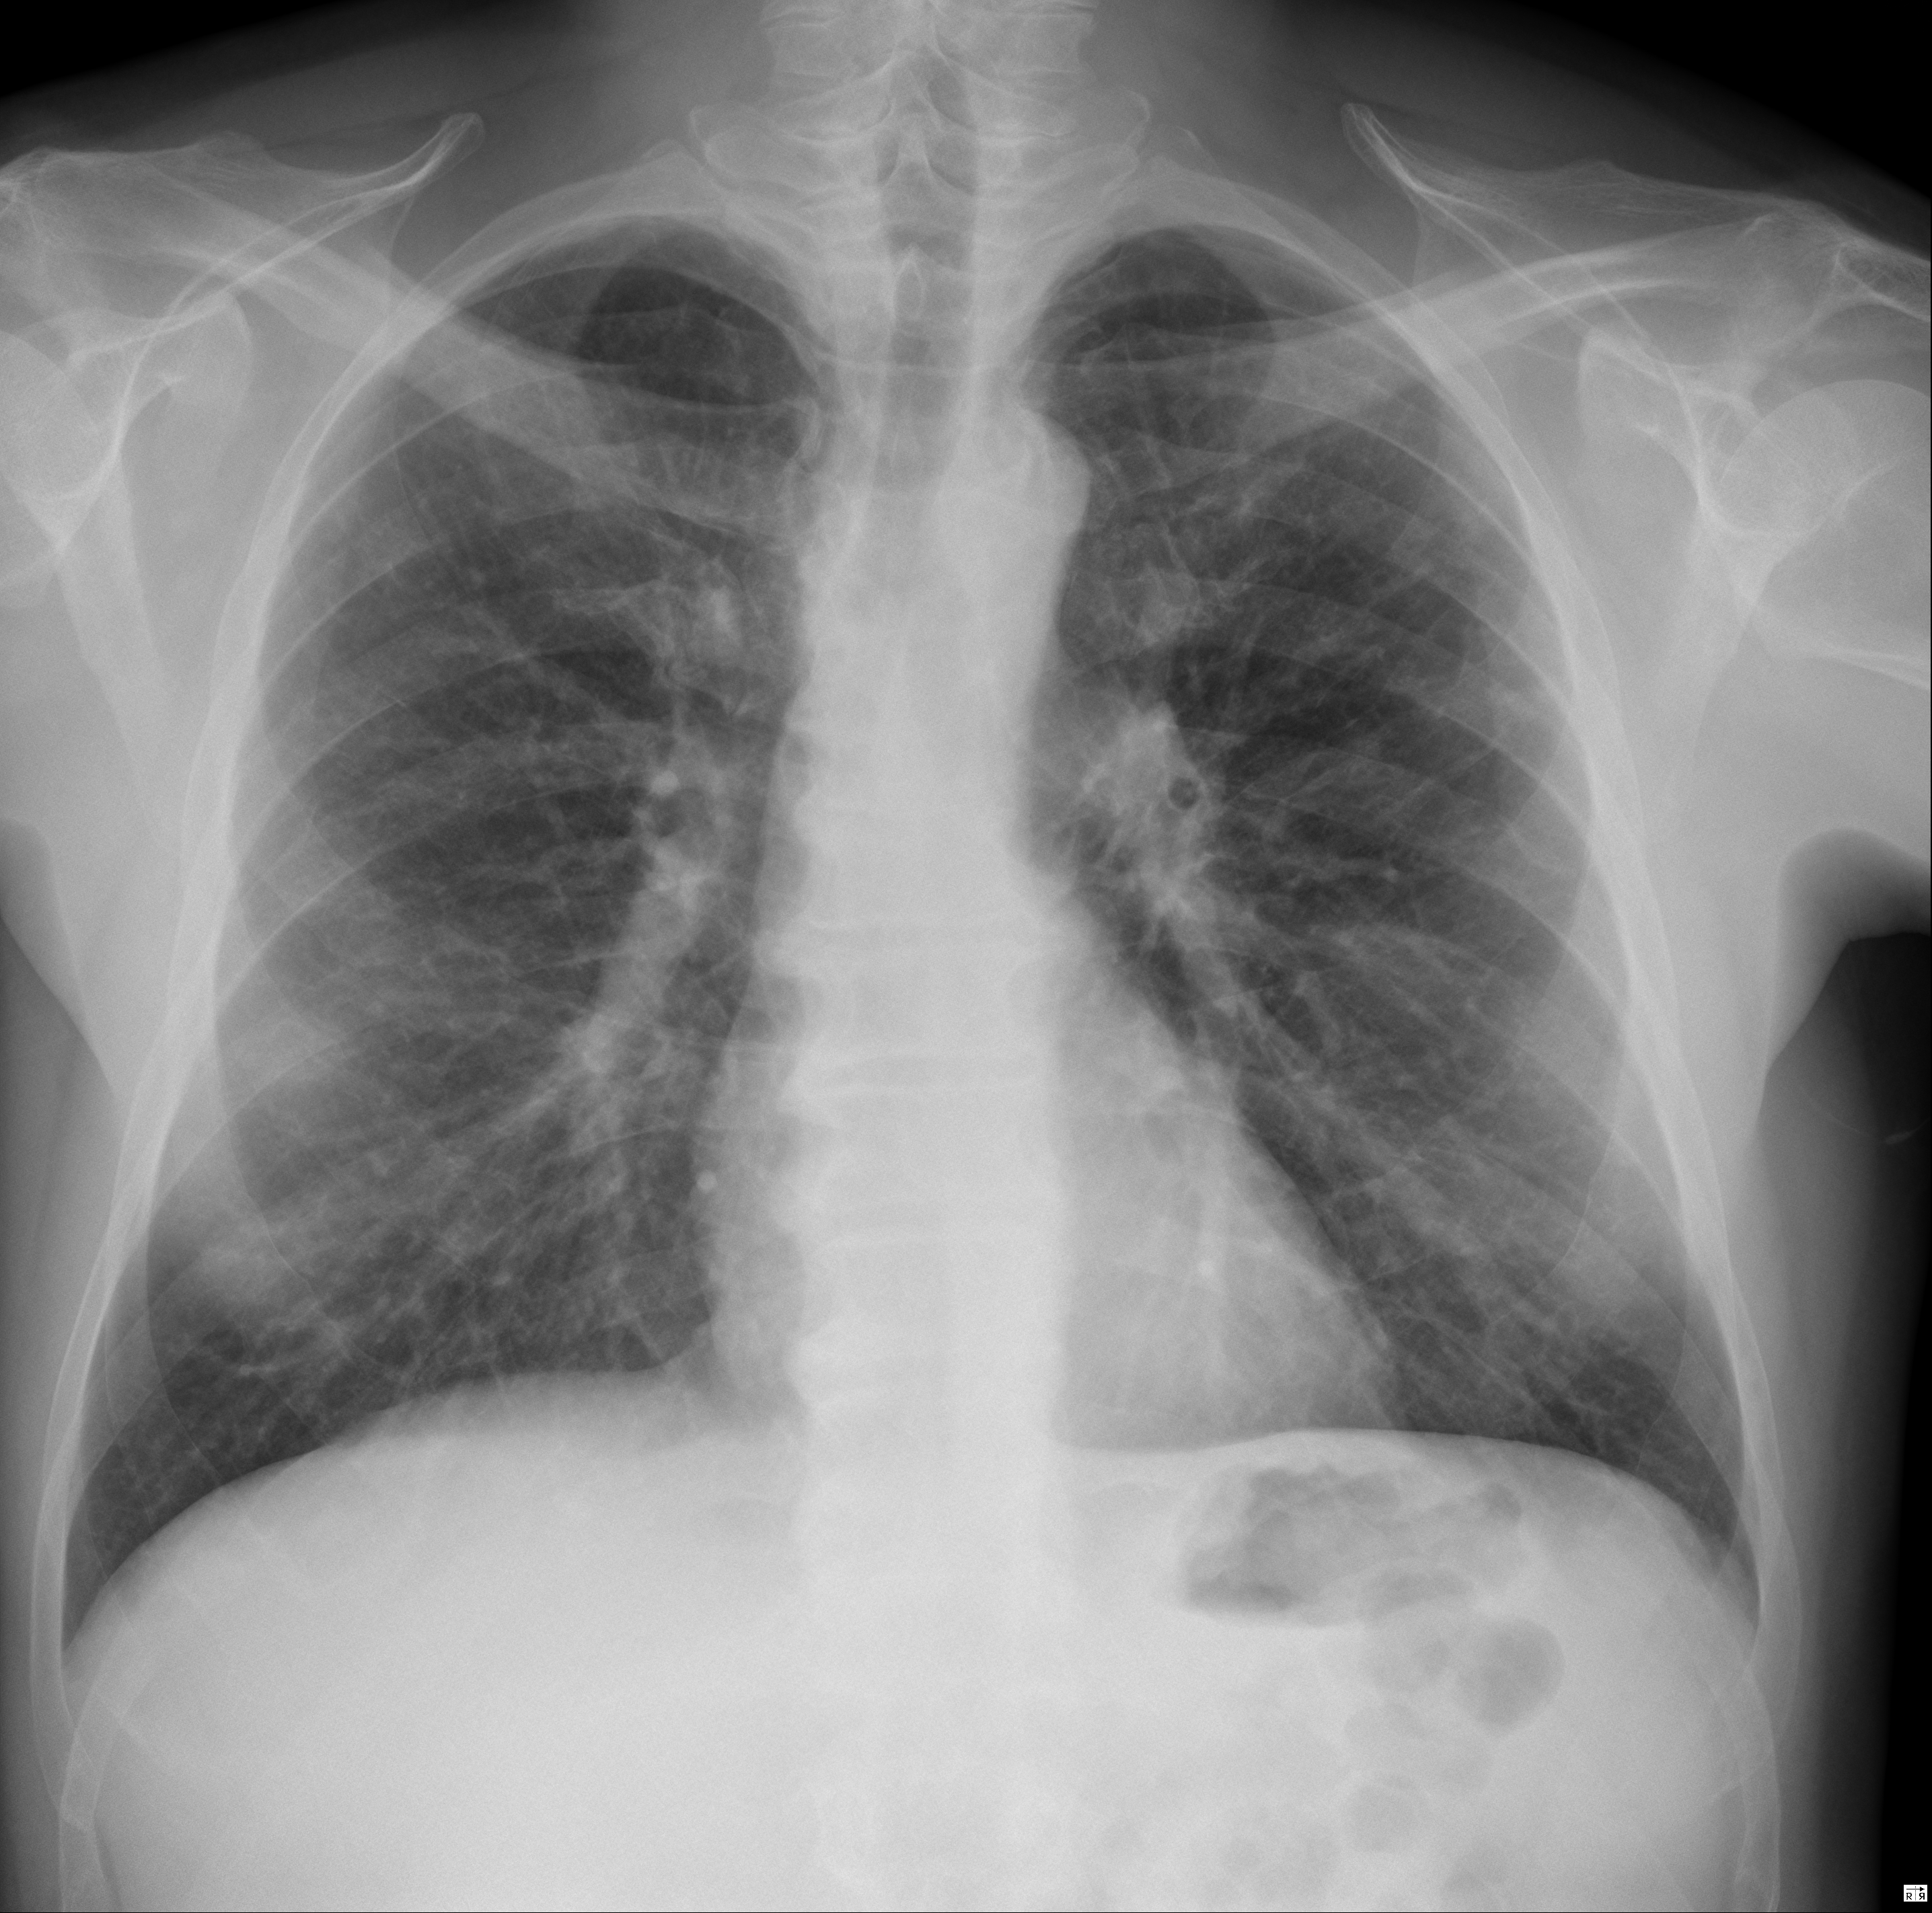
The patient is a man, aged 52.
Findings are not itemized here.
This is a chest radiograph in the PA projection.
SARS-CoV-2 swab:
Negative.